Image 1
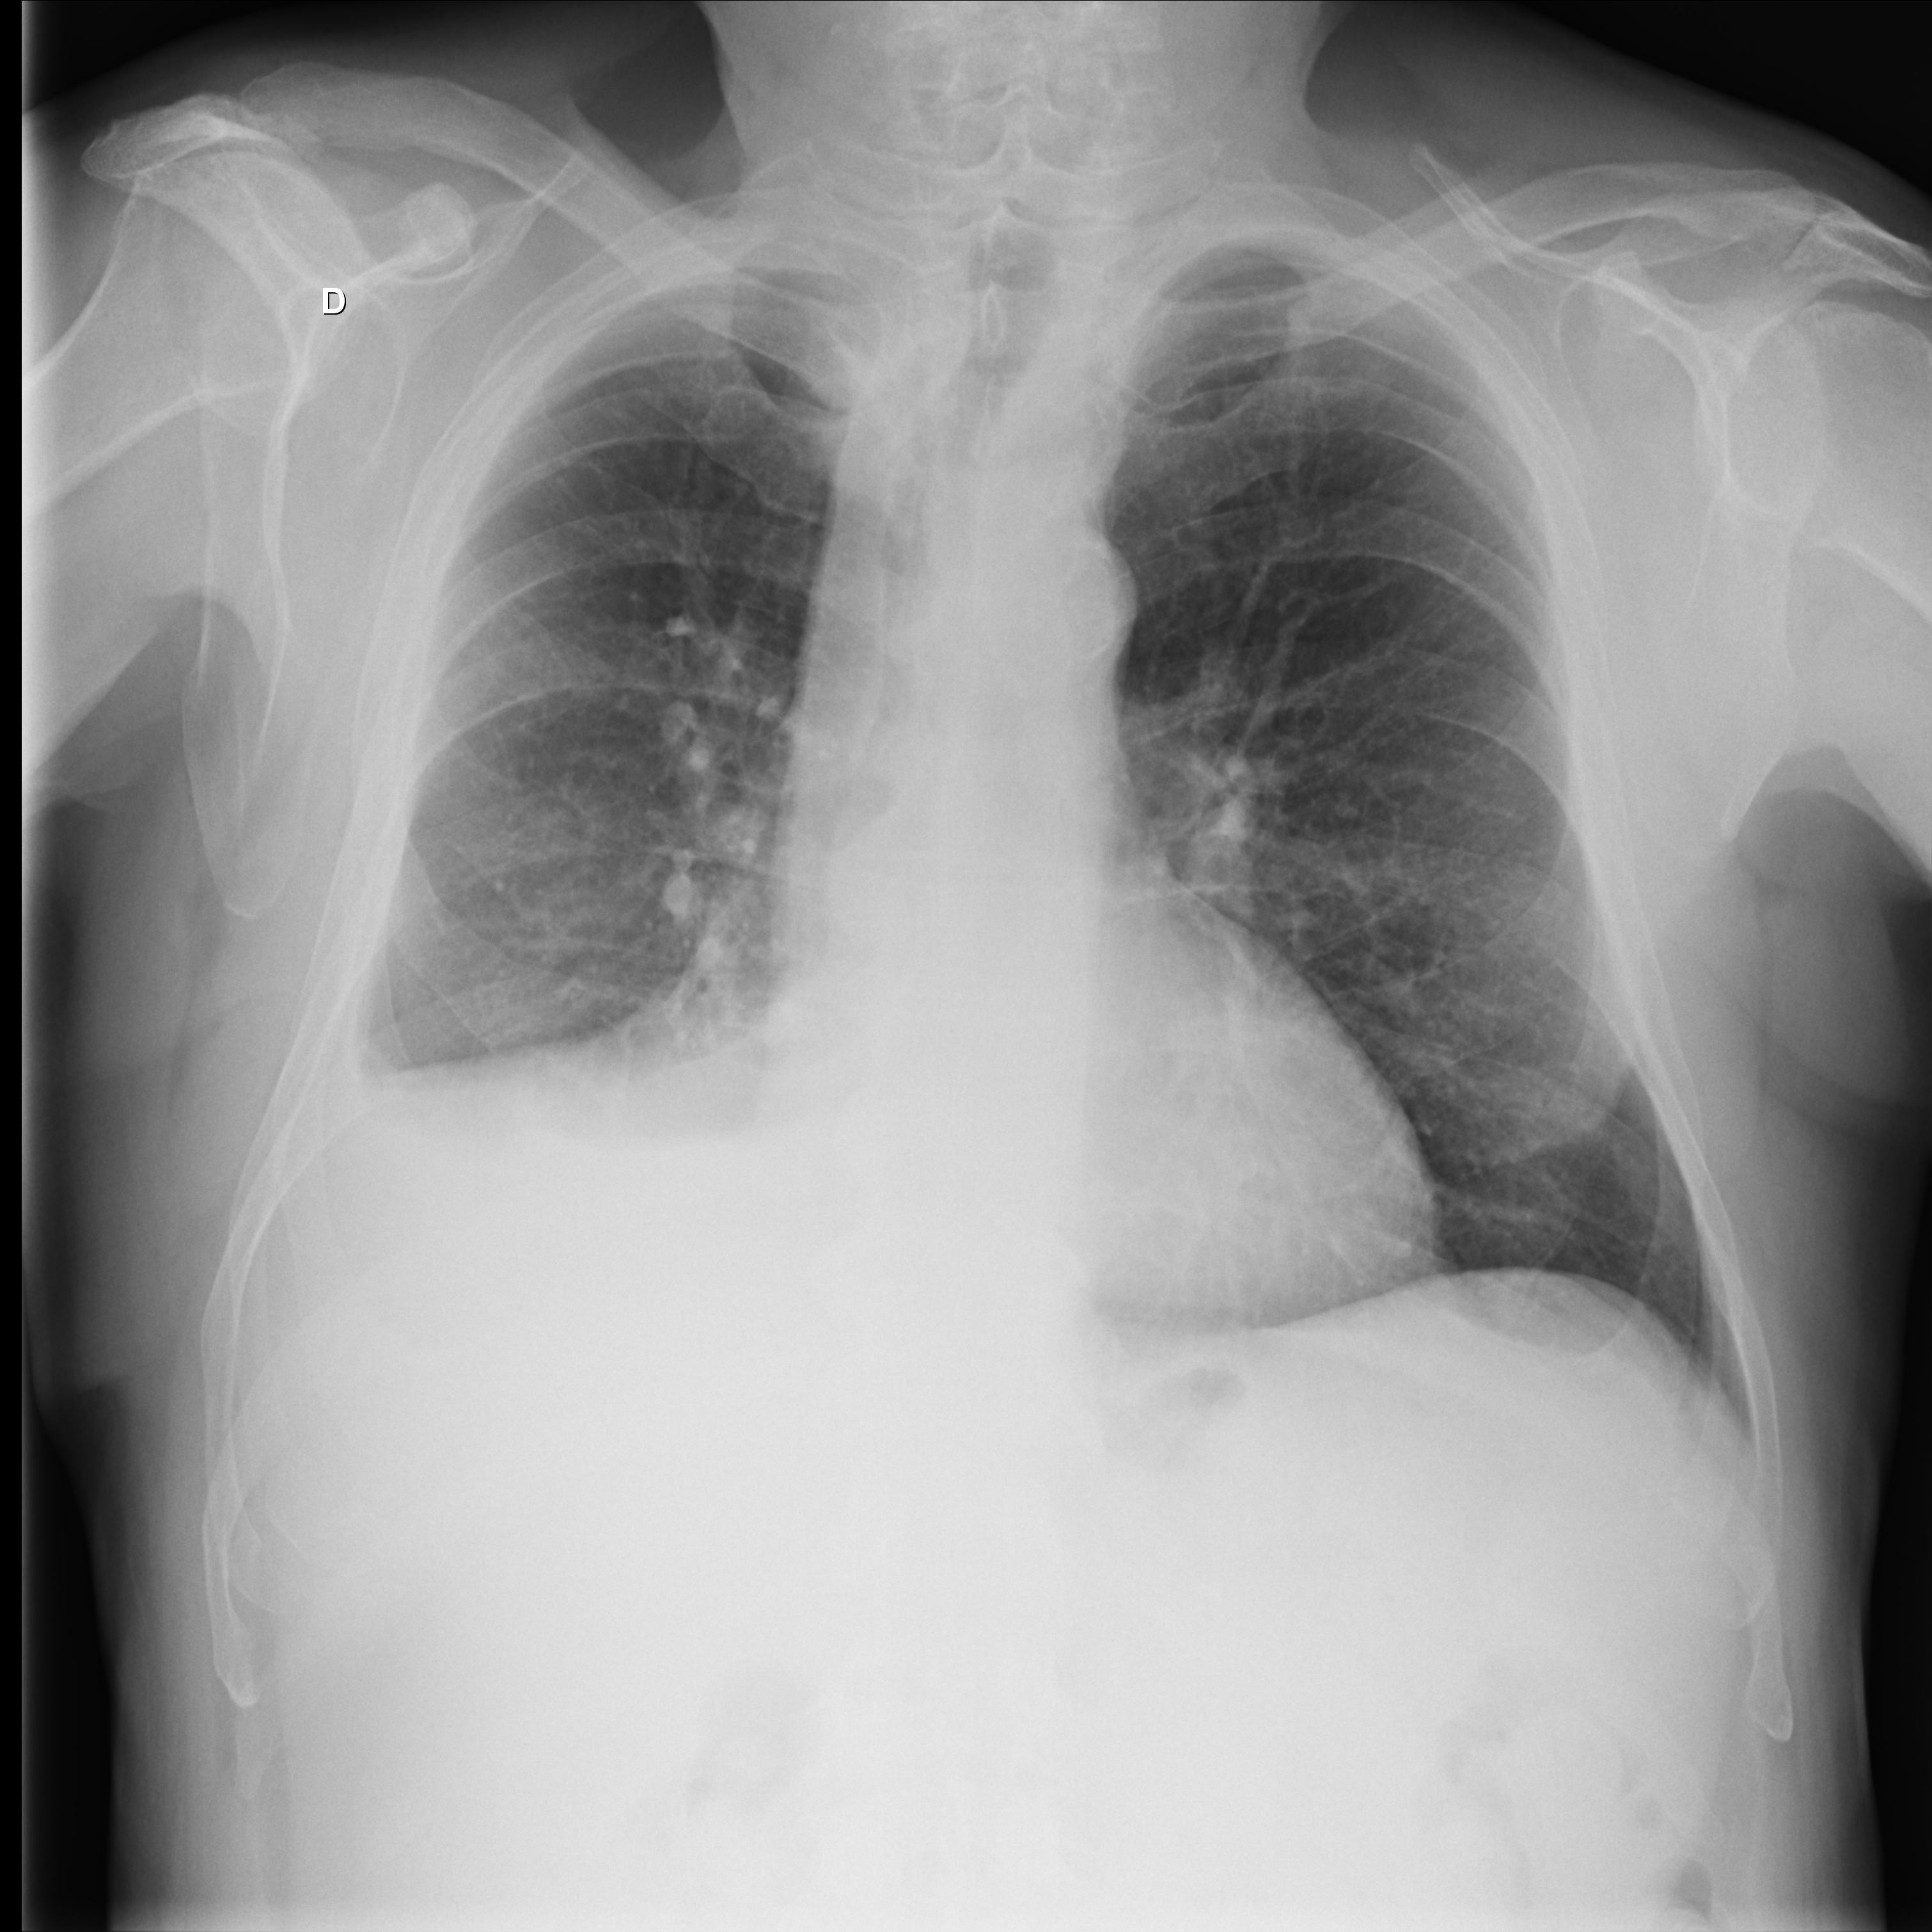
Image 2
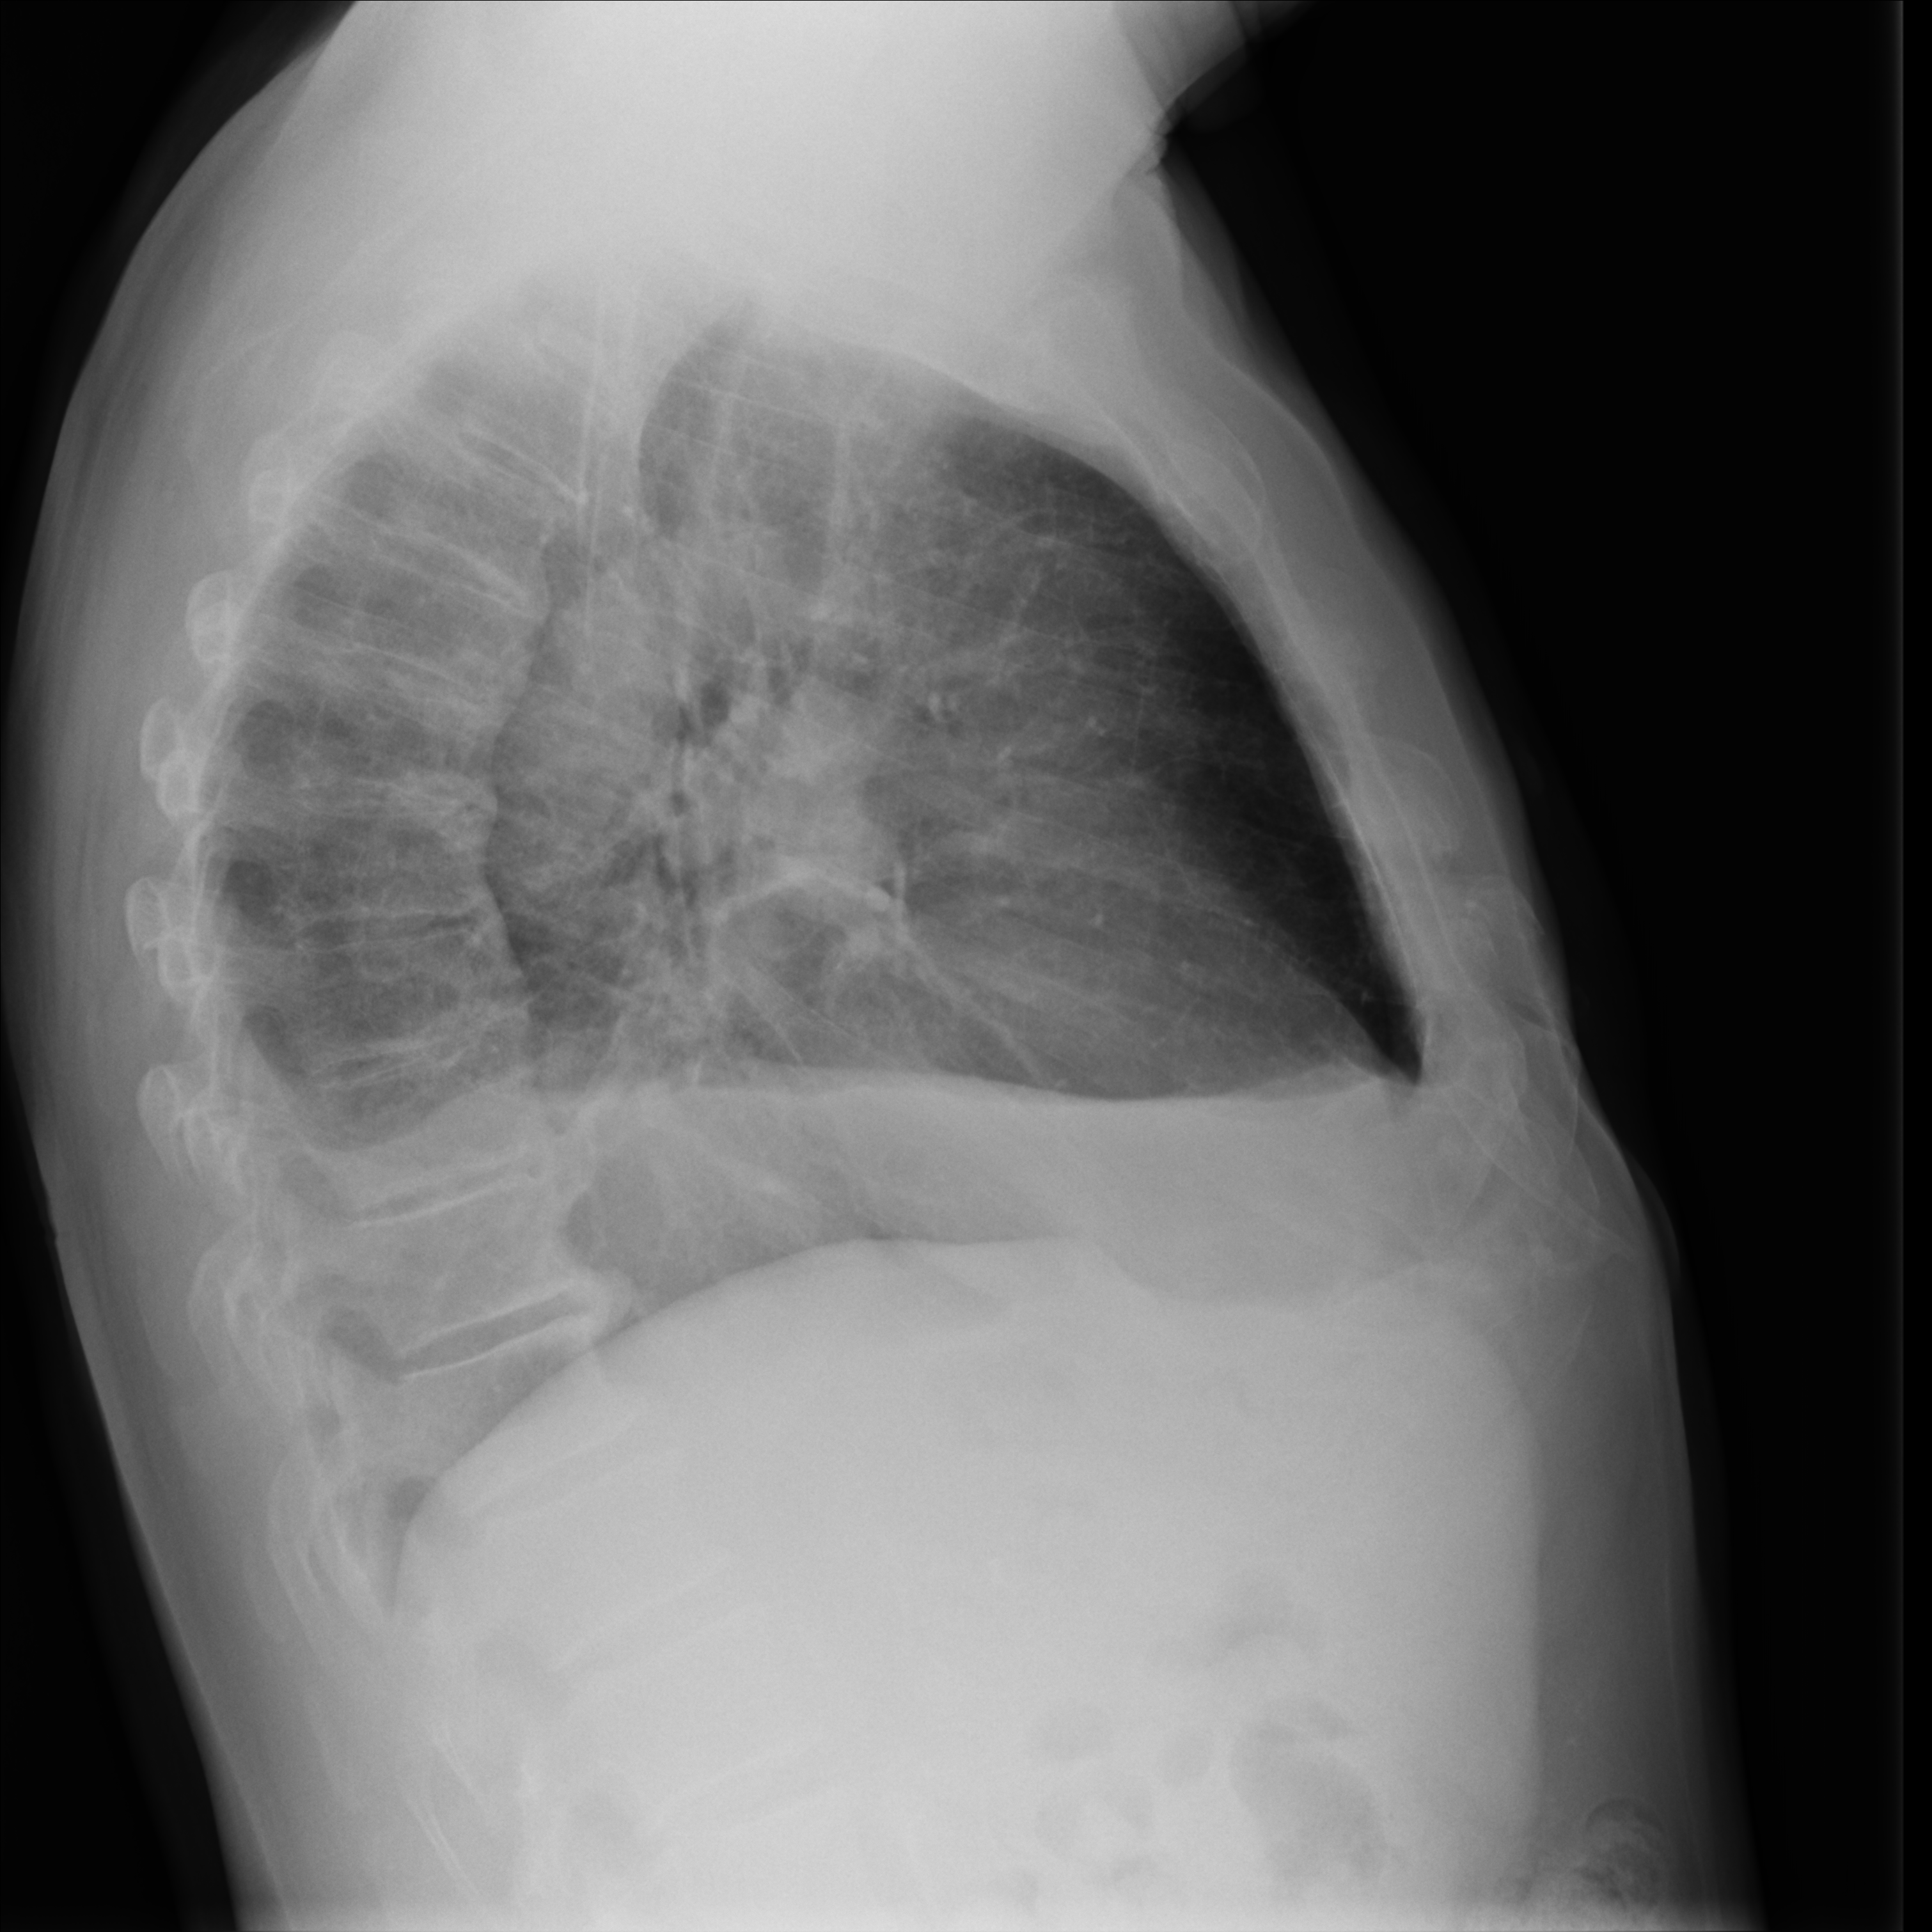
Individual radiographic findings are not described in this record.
Chest radiographs from one examination: PA (Image 1), lateral (Image 2).
LABORATORY (SARS-CoV-2, nasopharyngeal swab):
Negative (virus not detected).
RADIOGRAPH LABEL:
Abnormal (finding recorded).